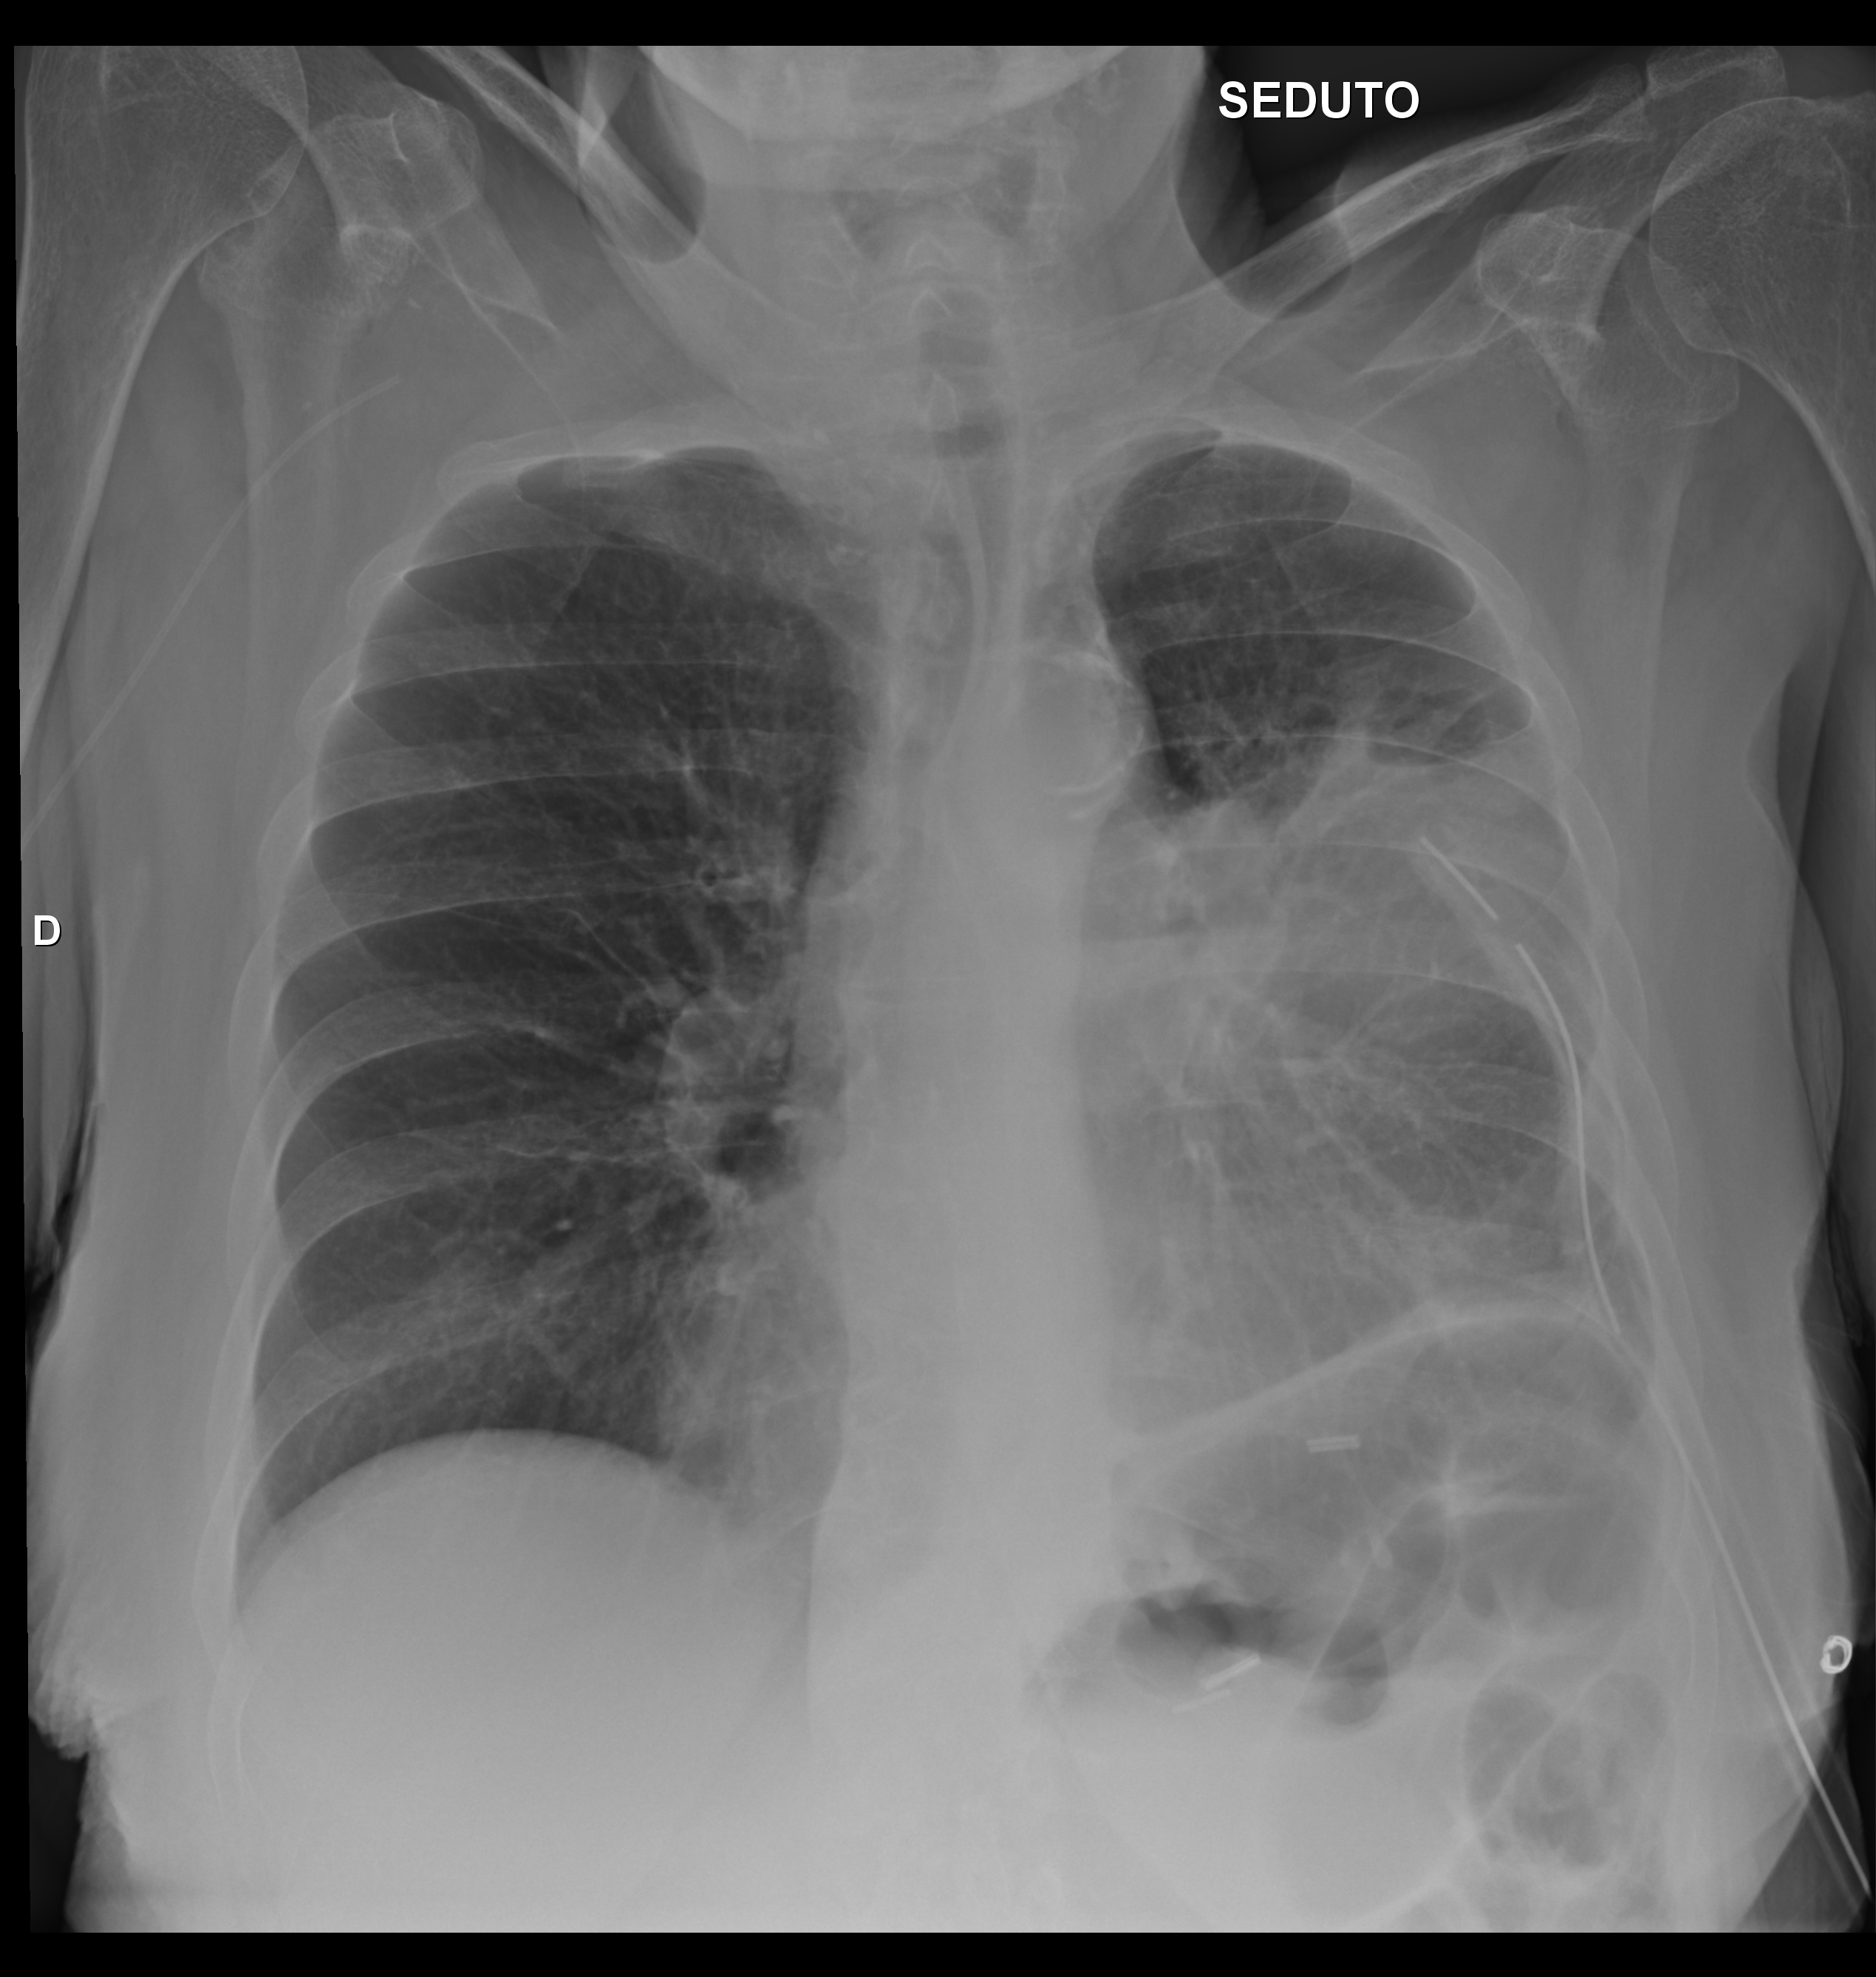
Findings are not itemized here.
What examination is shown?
Radiograph of the thorax, AP projection.
The patient's COVID-19 swab test came back positive.